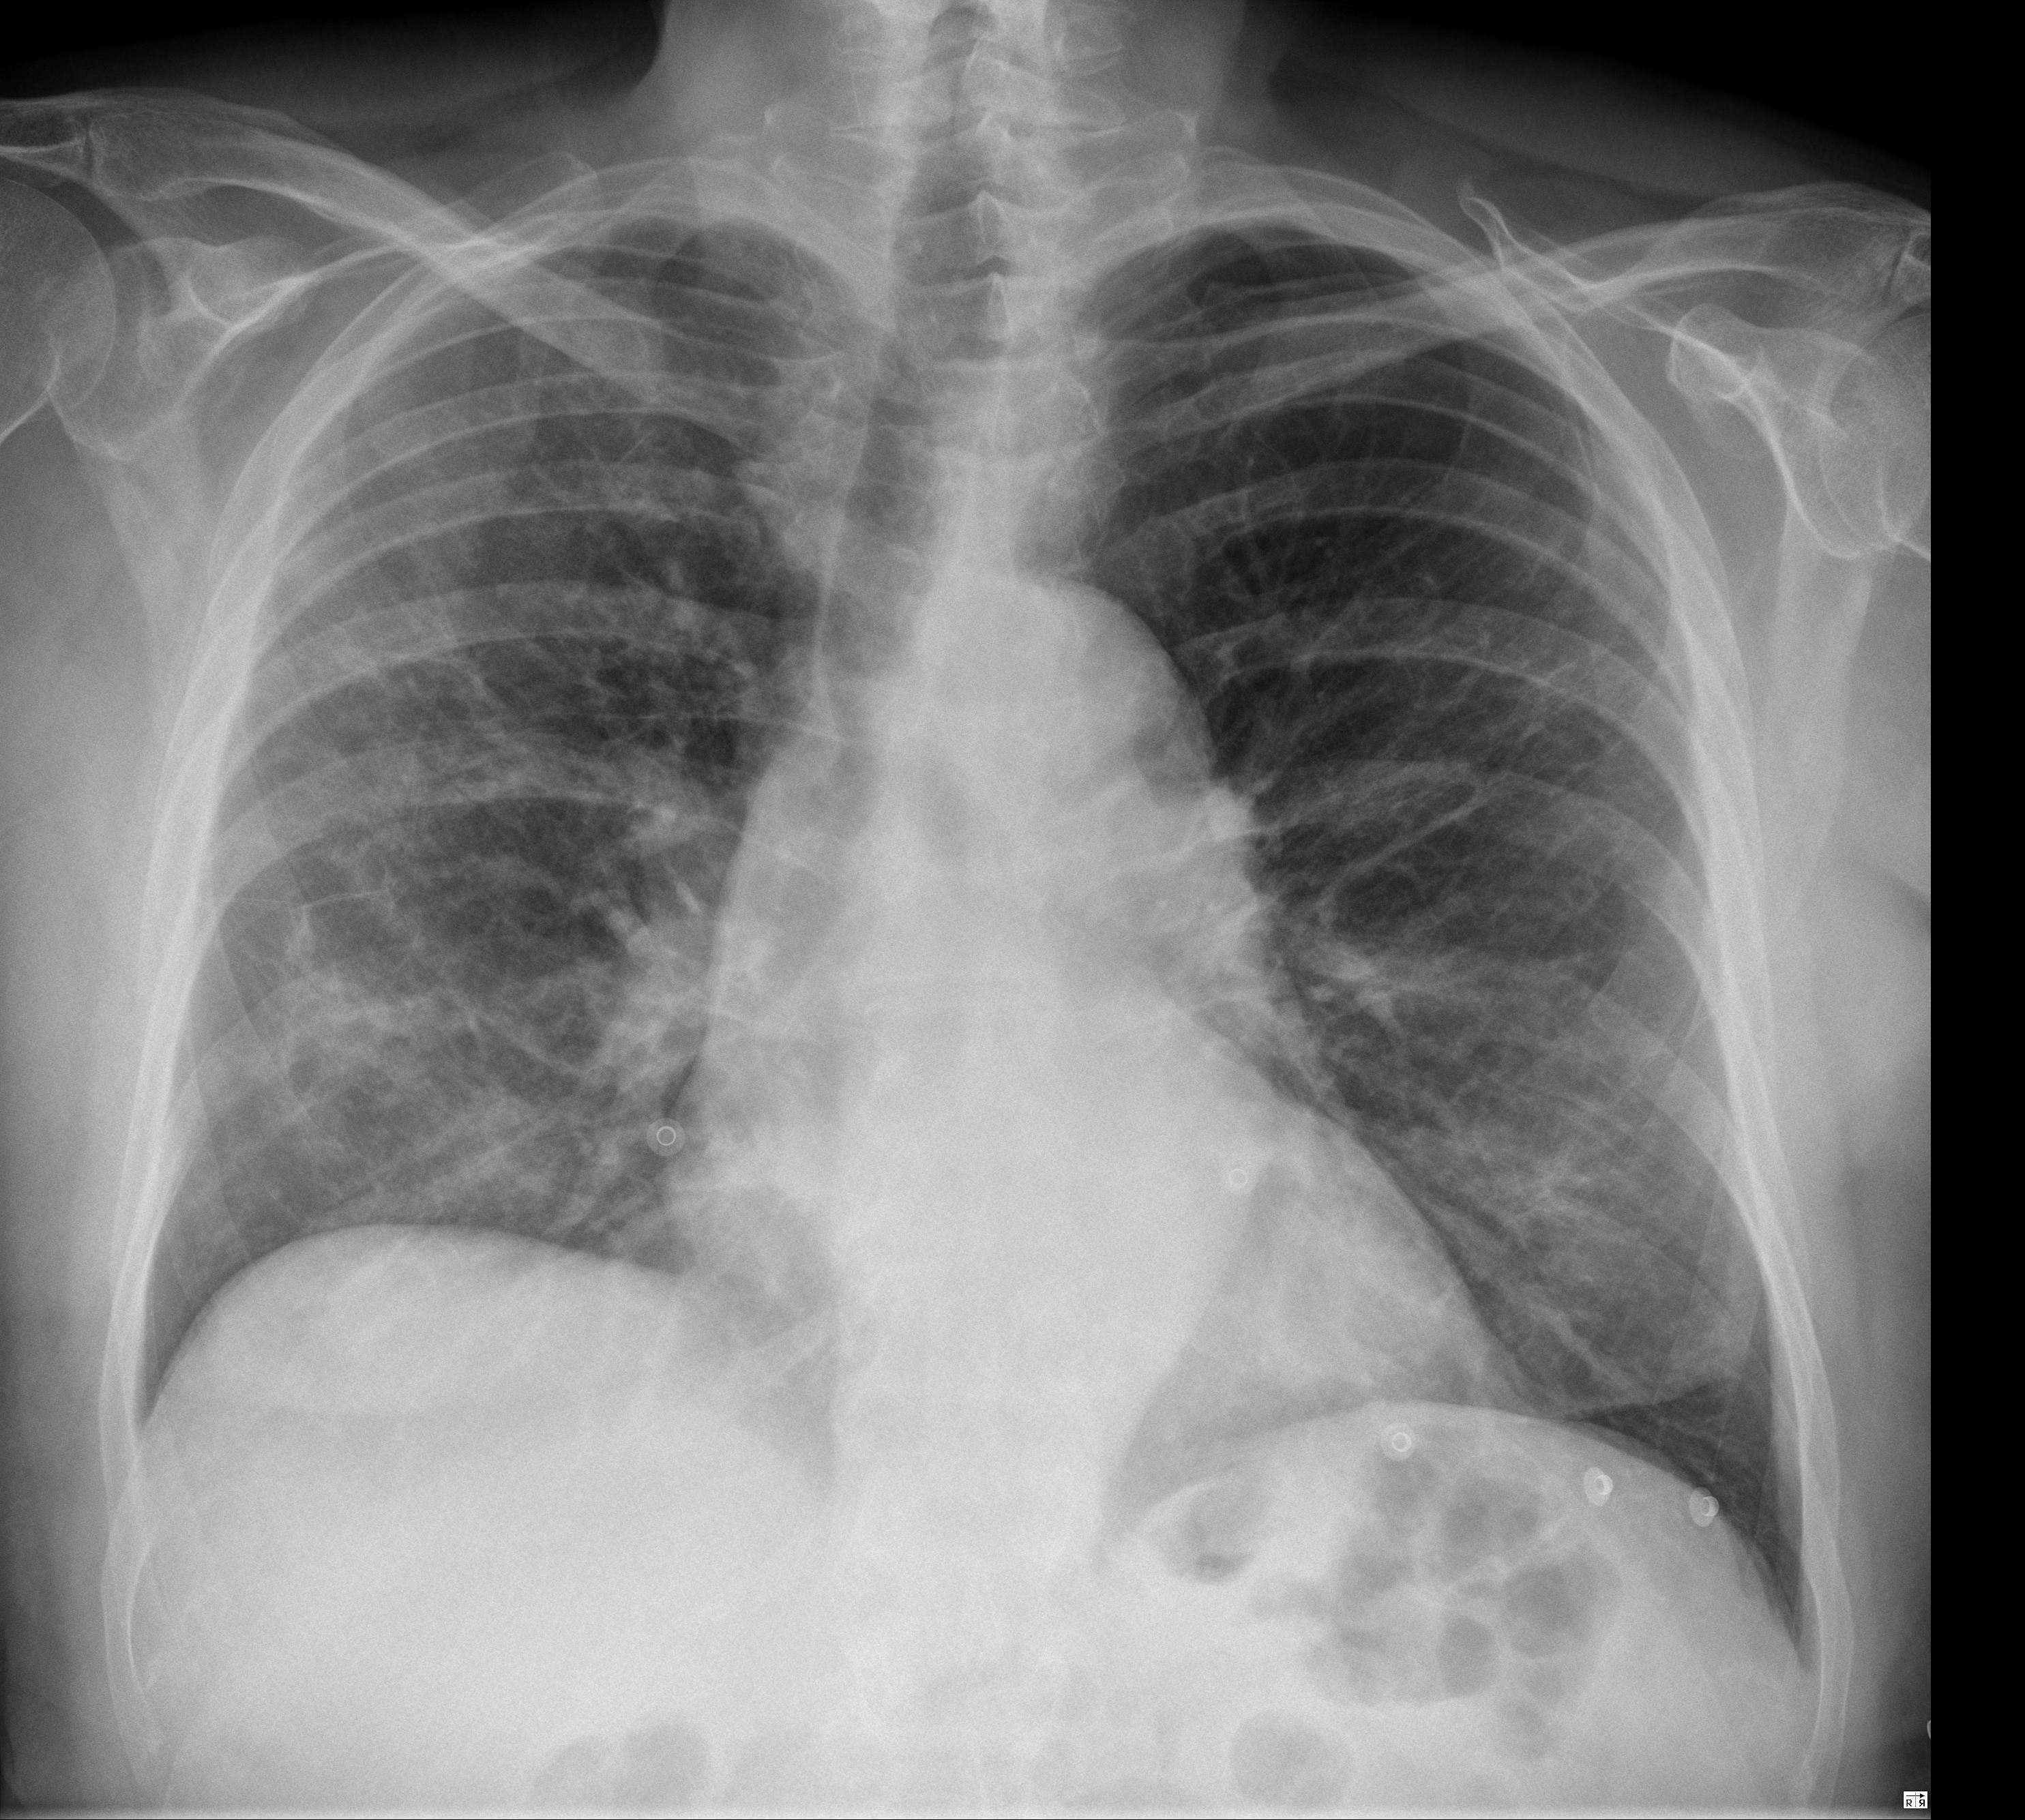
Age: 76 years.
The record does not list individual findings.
{
  "exam": "CXR",
  "projection": "PA (posteroanterior)",
  "sex": "male",
  "covid19_swab": "positive (virus detected)"
}